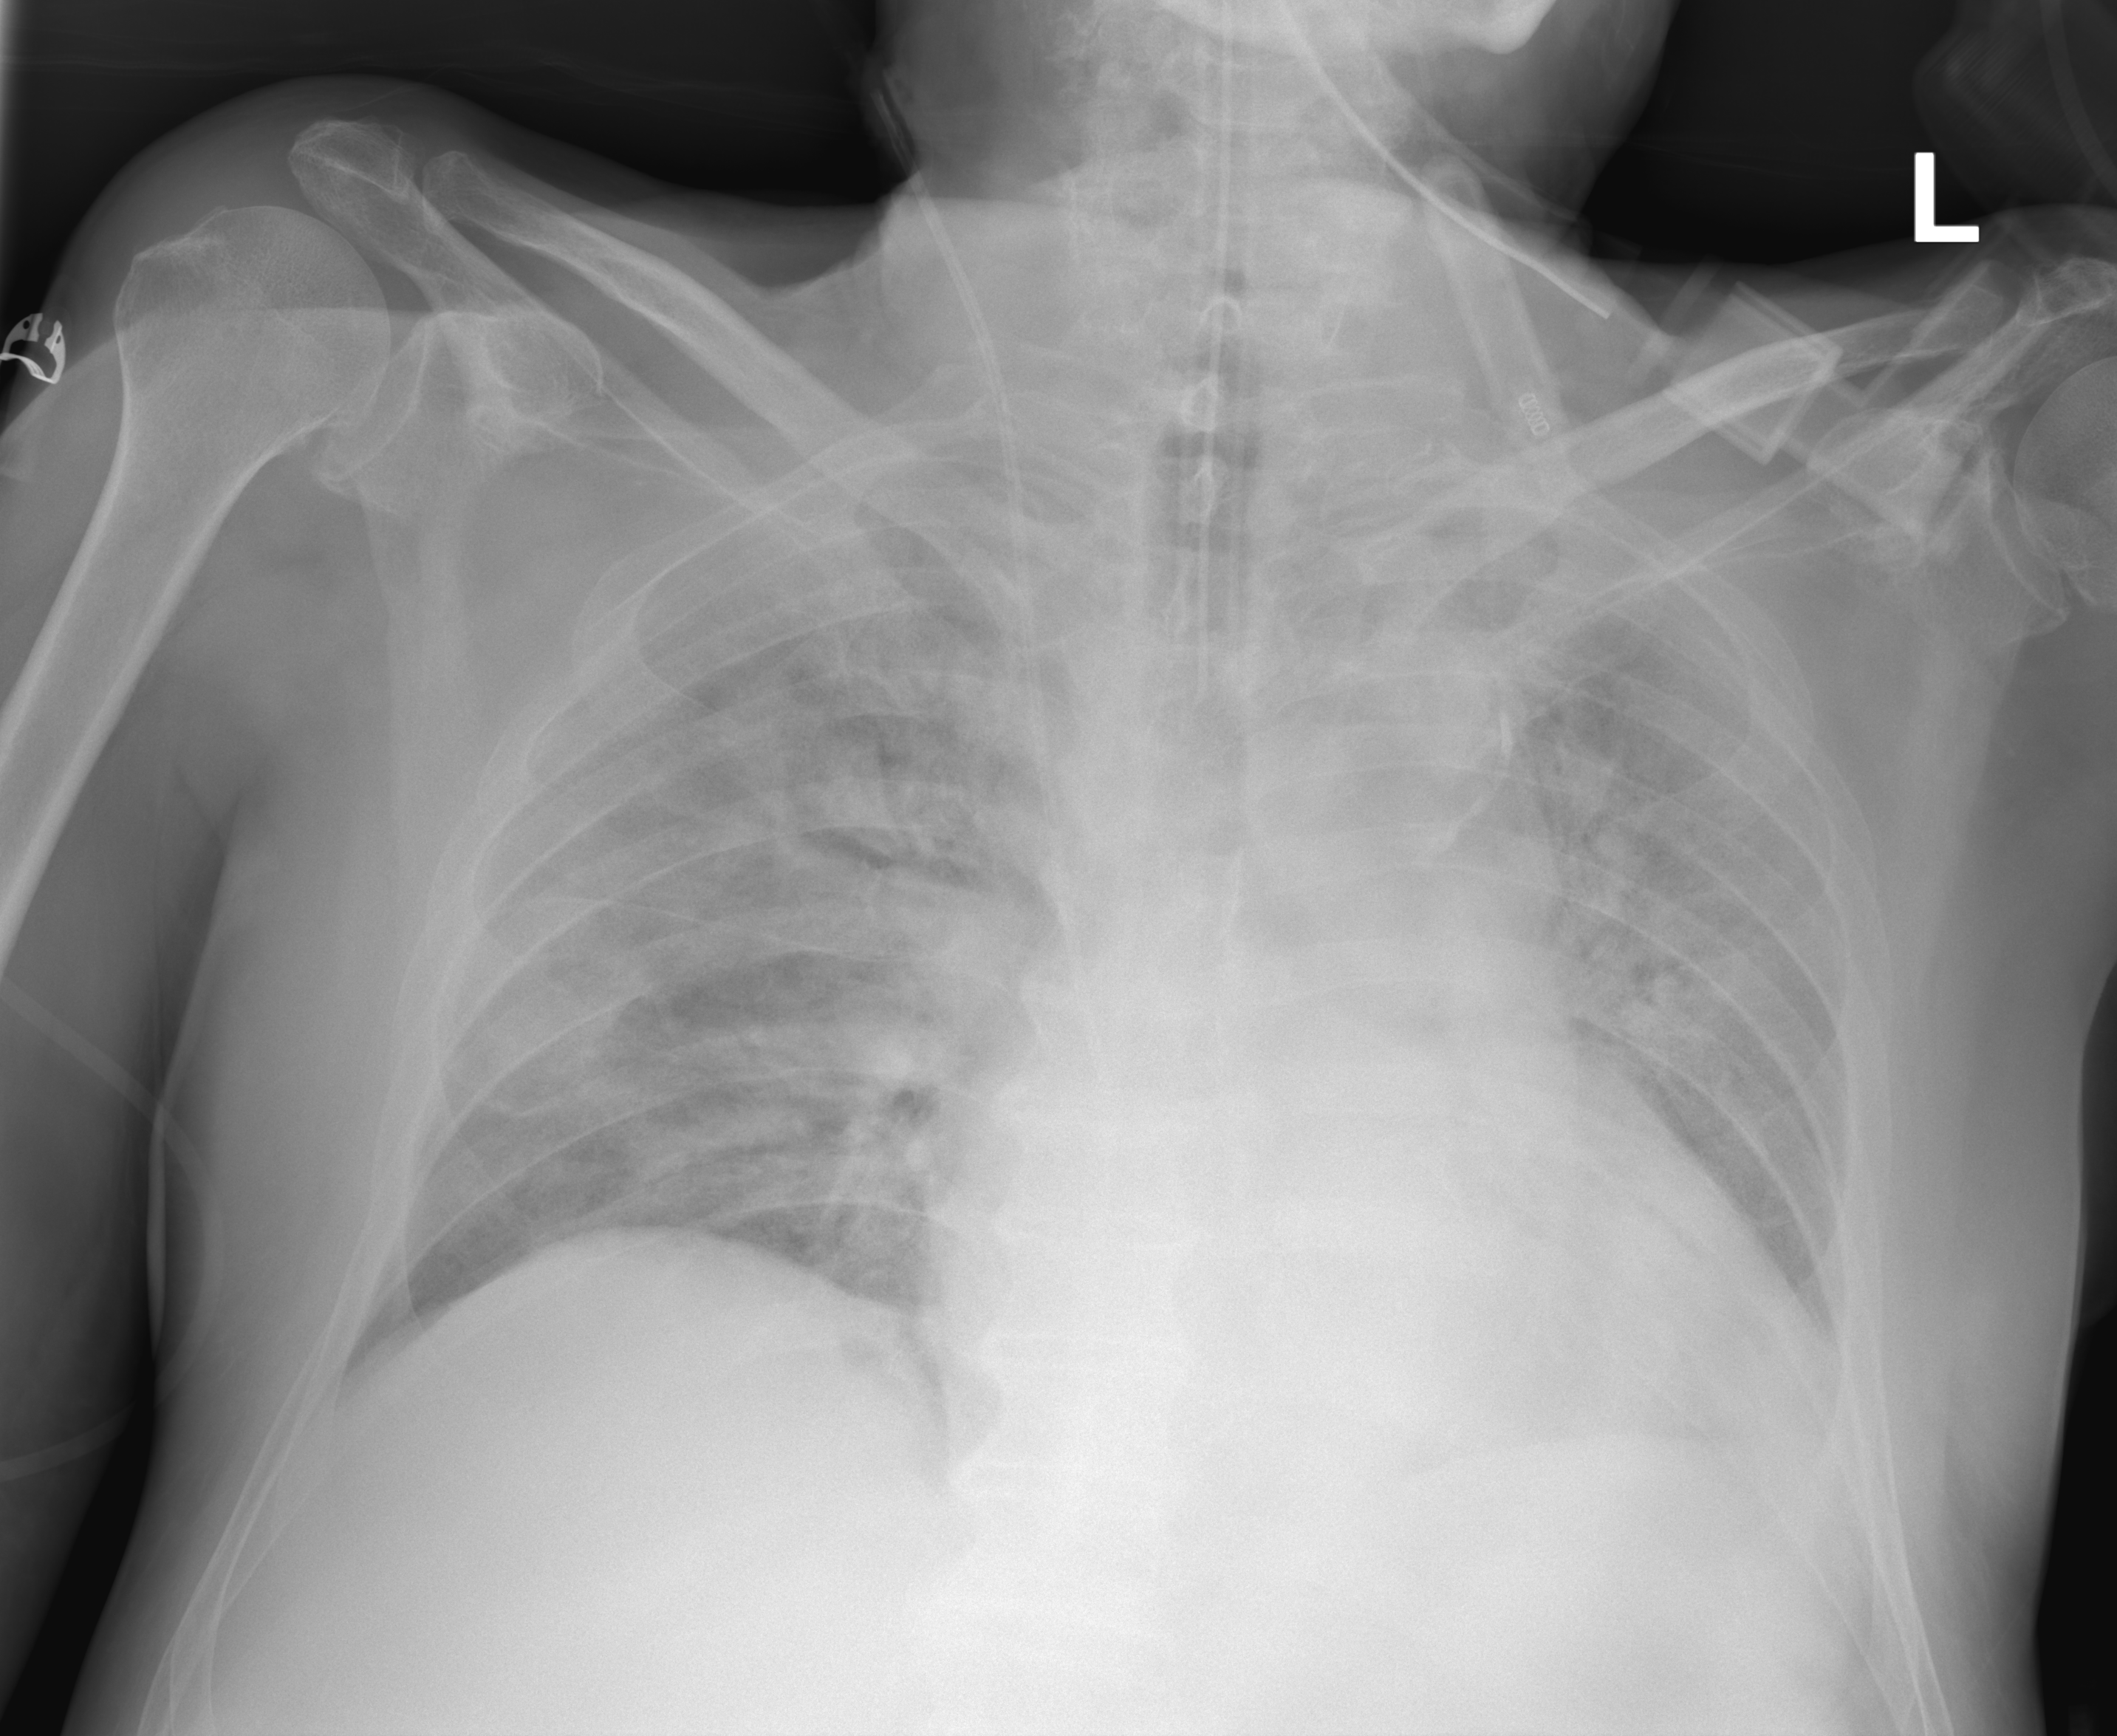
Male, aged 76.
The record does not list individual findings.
This is a chest radiograph in the AP (anteroposterior) projection.
LABORATORY (SARS-CoV-2, nasopharyngeal swab):
Positive.
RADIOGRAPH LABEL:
Abnormal finding present.